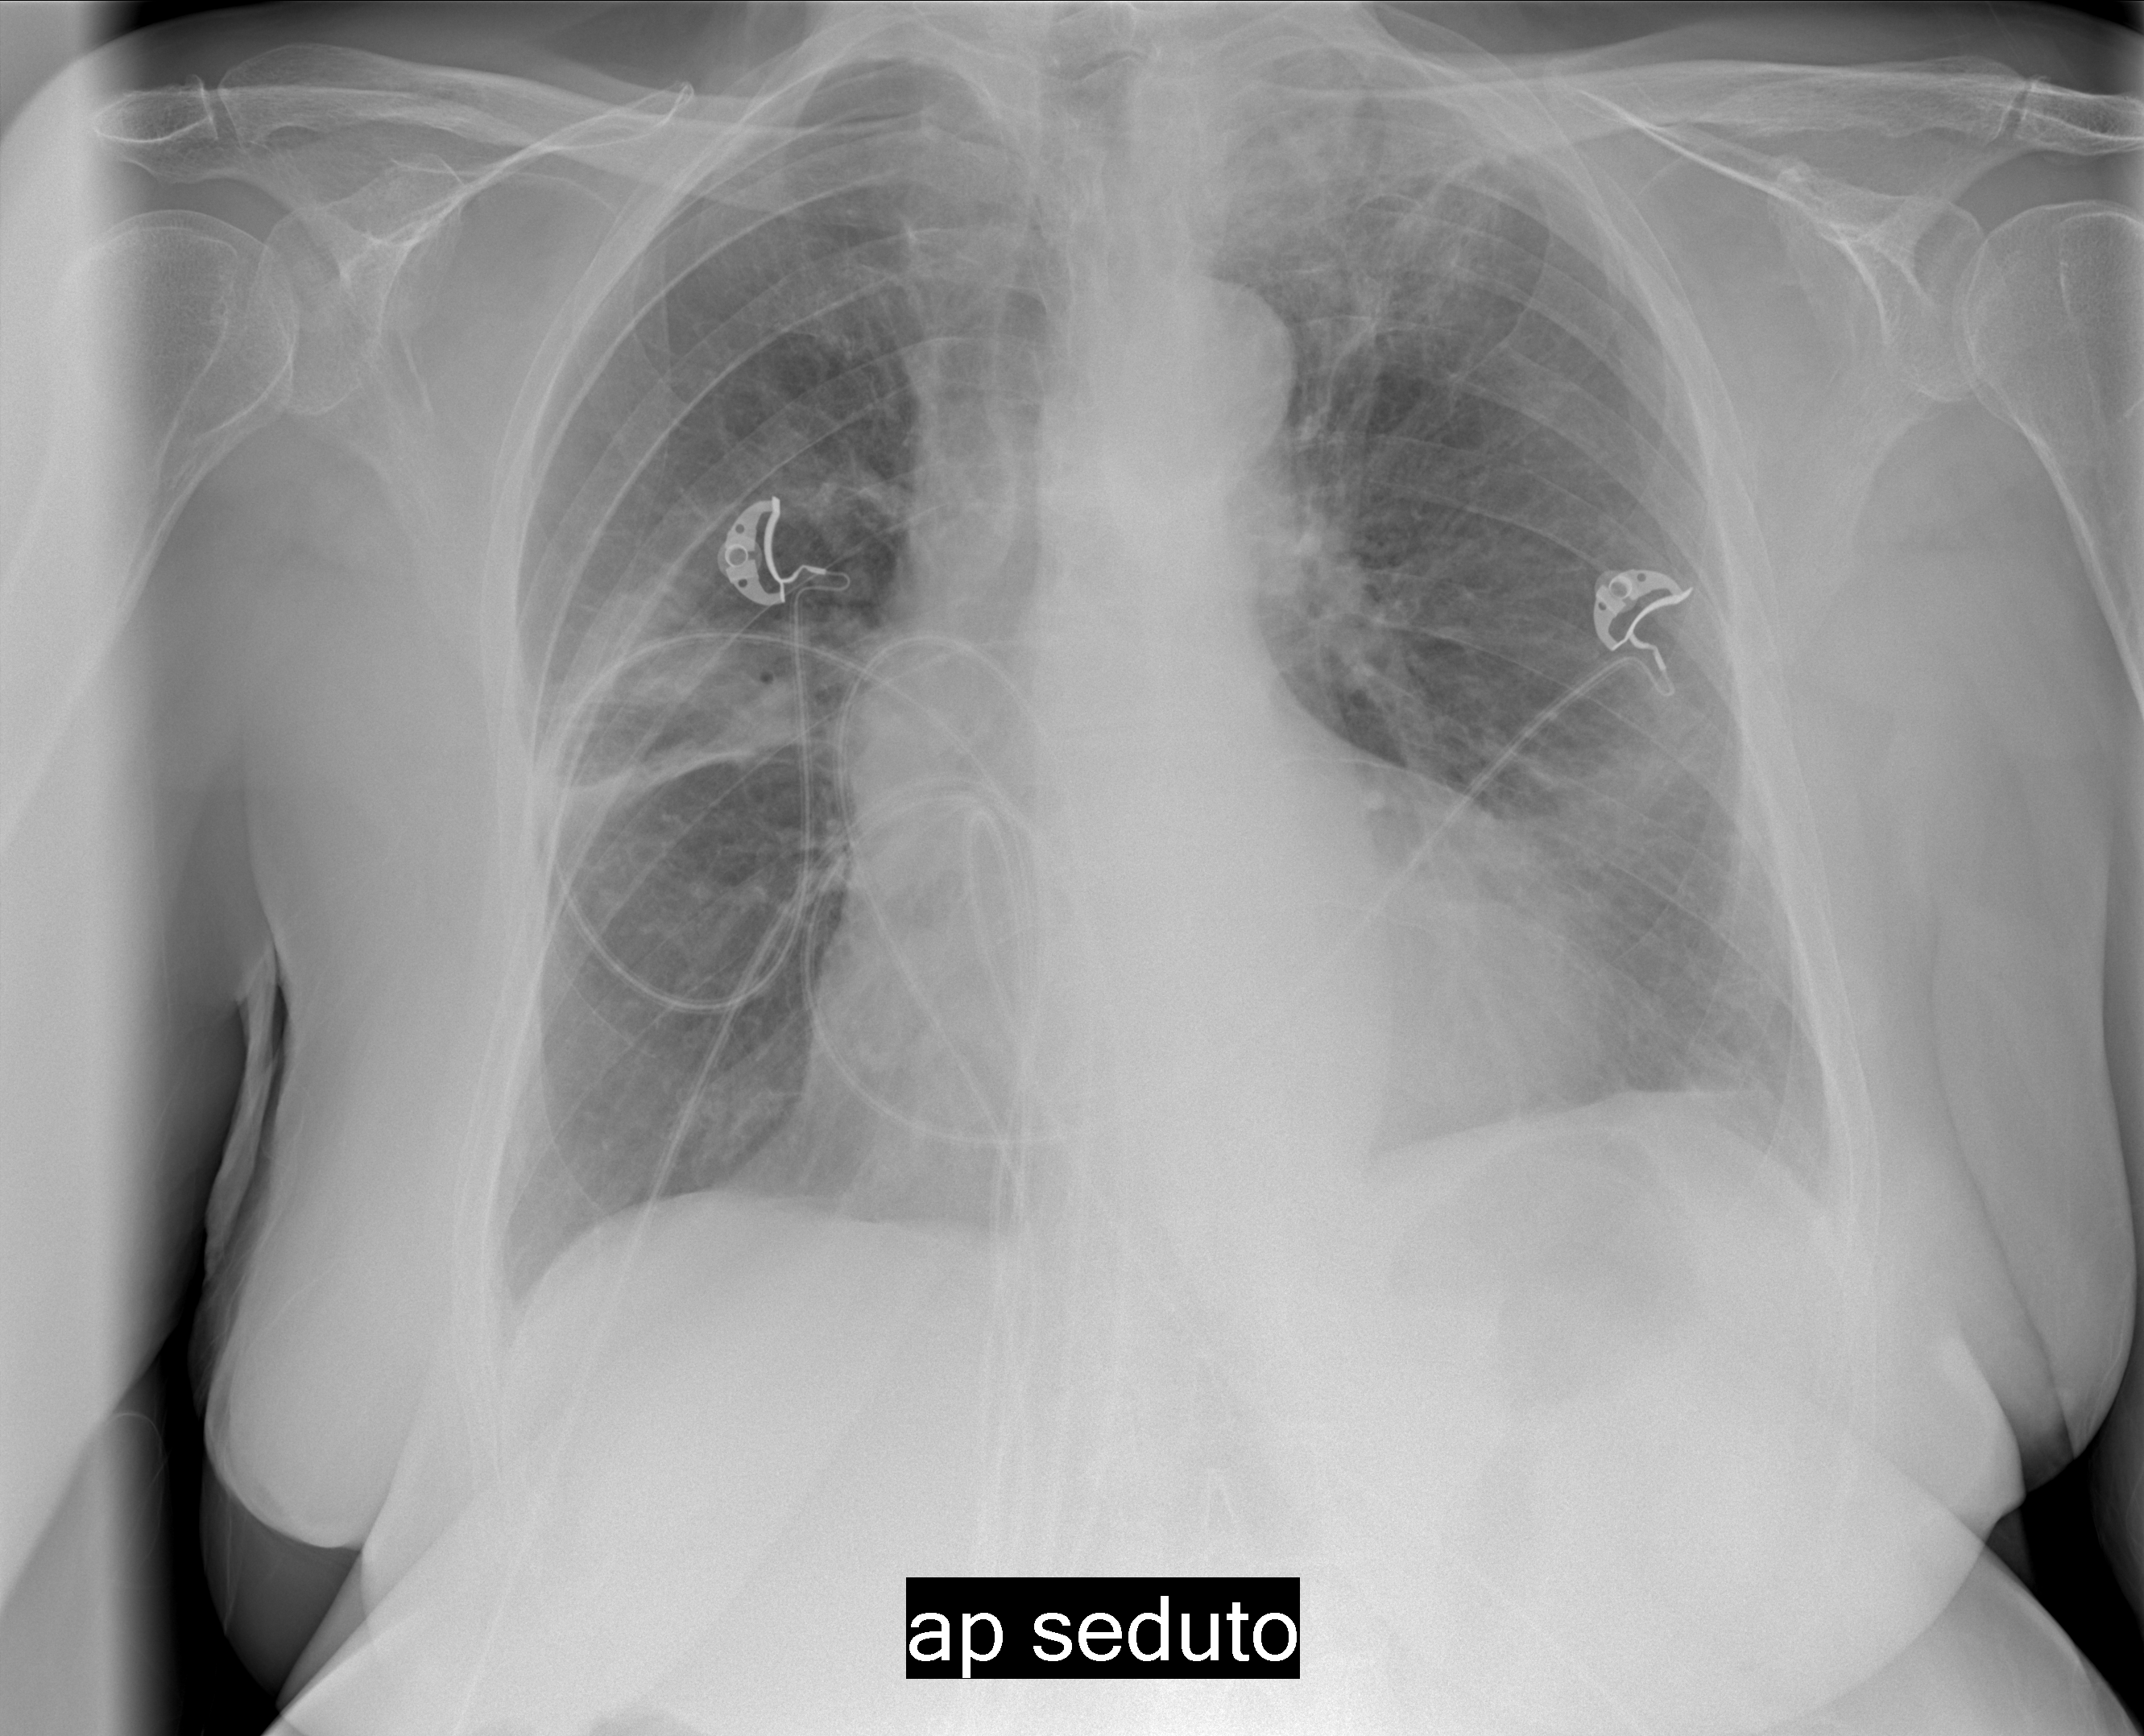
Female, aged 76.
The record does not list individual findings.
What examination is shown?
Radiograph of the thorax, AP (anteroposterior) projection.
Laboratory testing of a nasopharyngeal swab was positive for SARS-CoV-2.
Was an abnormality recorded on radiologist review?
Yes. A radiological abnormality was recorded on review by radiologists.